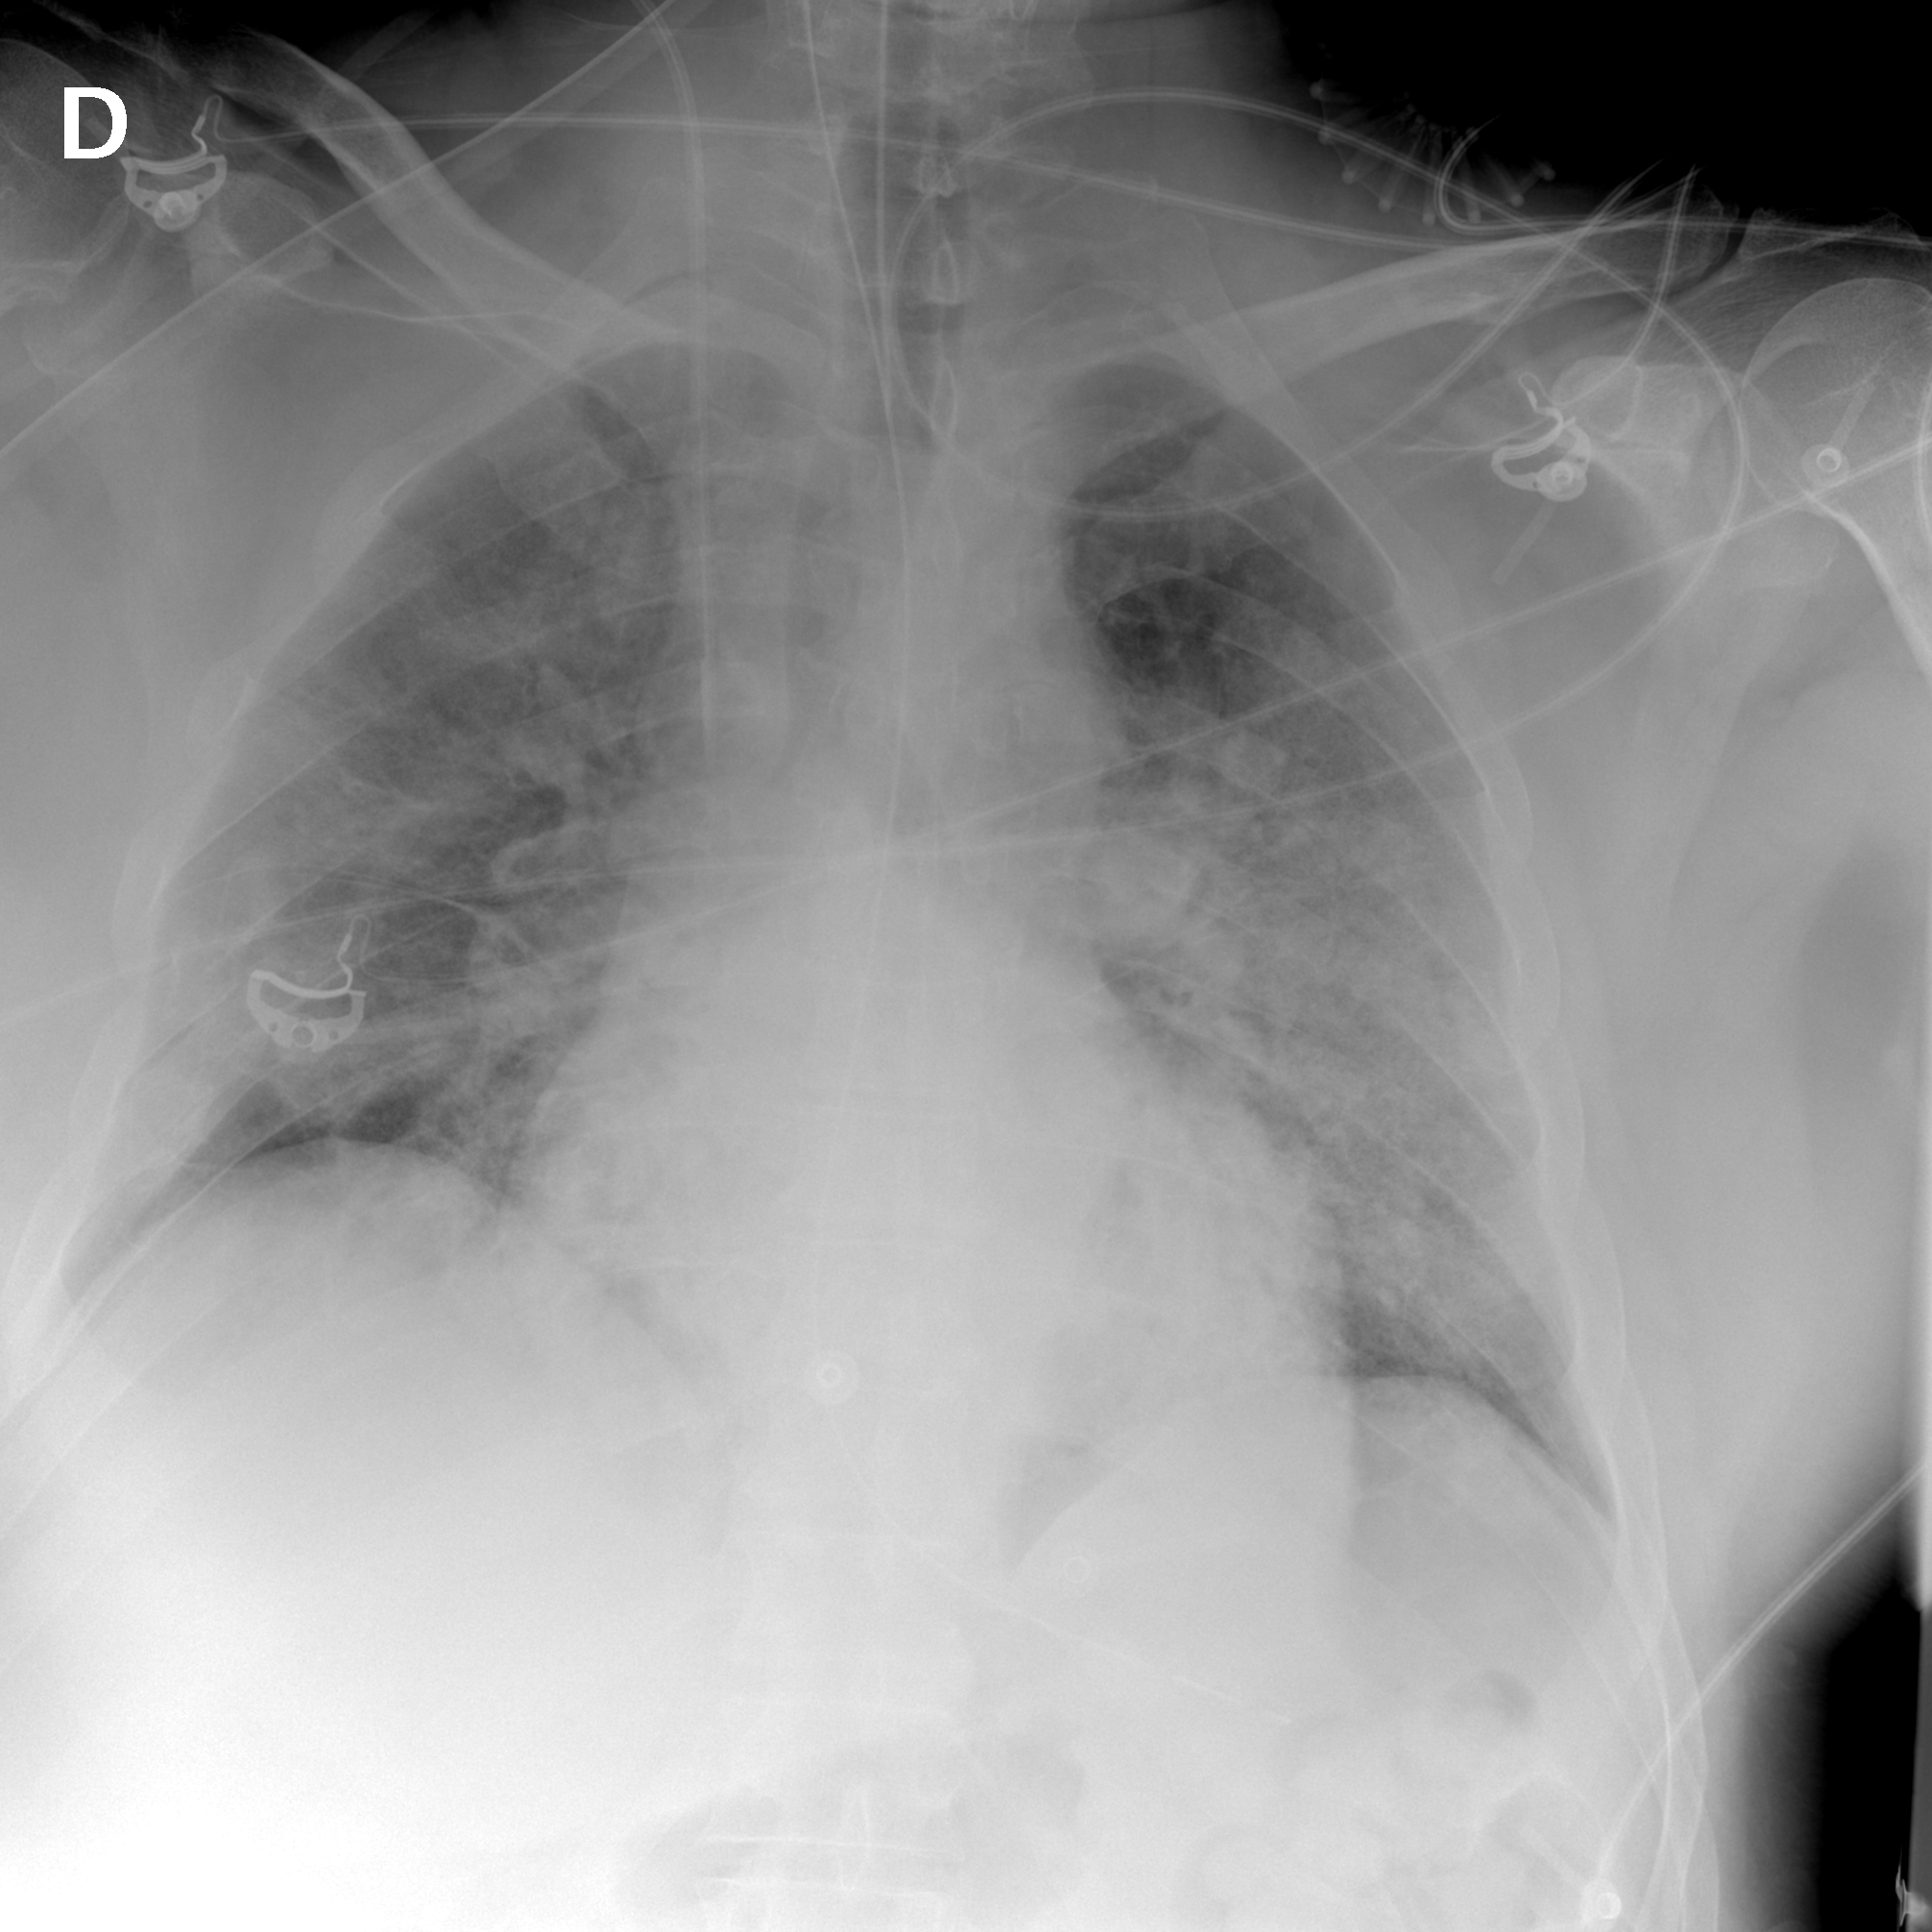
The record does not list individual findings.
CXR, anteroposterior (AP).
LABORATORY (SARS-CoV-2, nasopharyngeal swab):
Positive (virus detected).